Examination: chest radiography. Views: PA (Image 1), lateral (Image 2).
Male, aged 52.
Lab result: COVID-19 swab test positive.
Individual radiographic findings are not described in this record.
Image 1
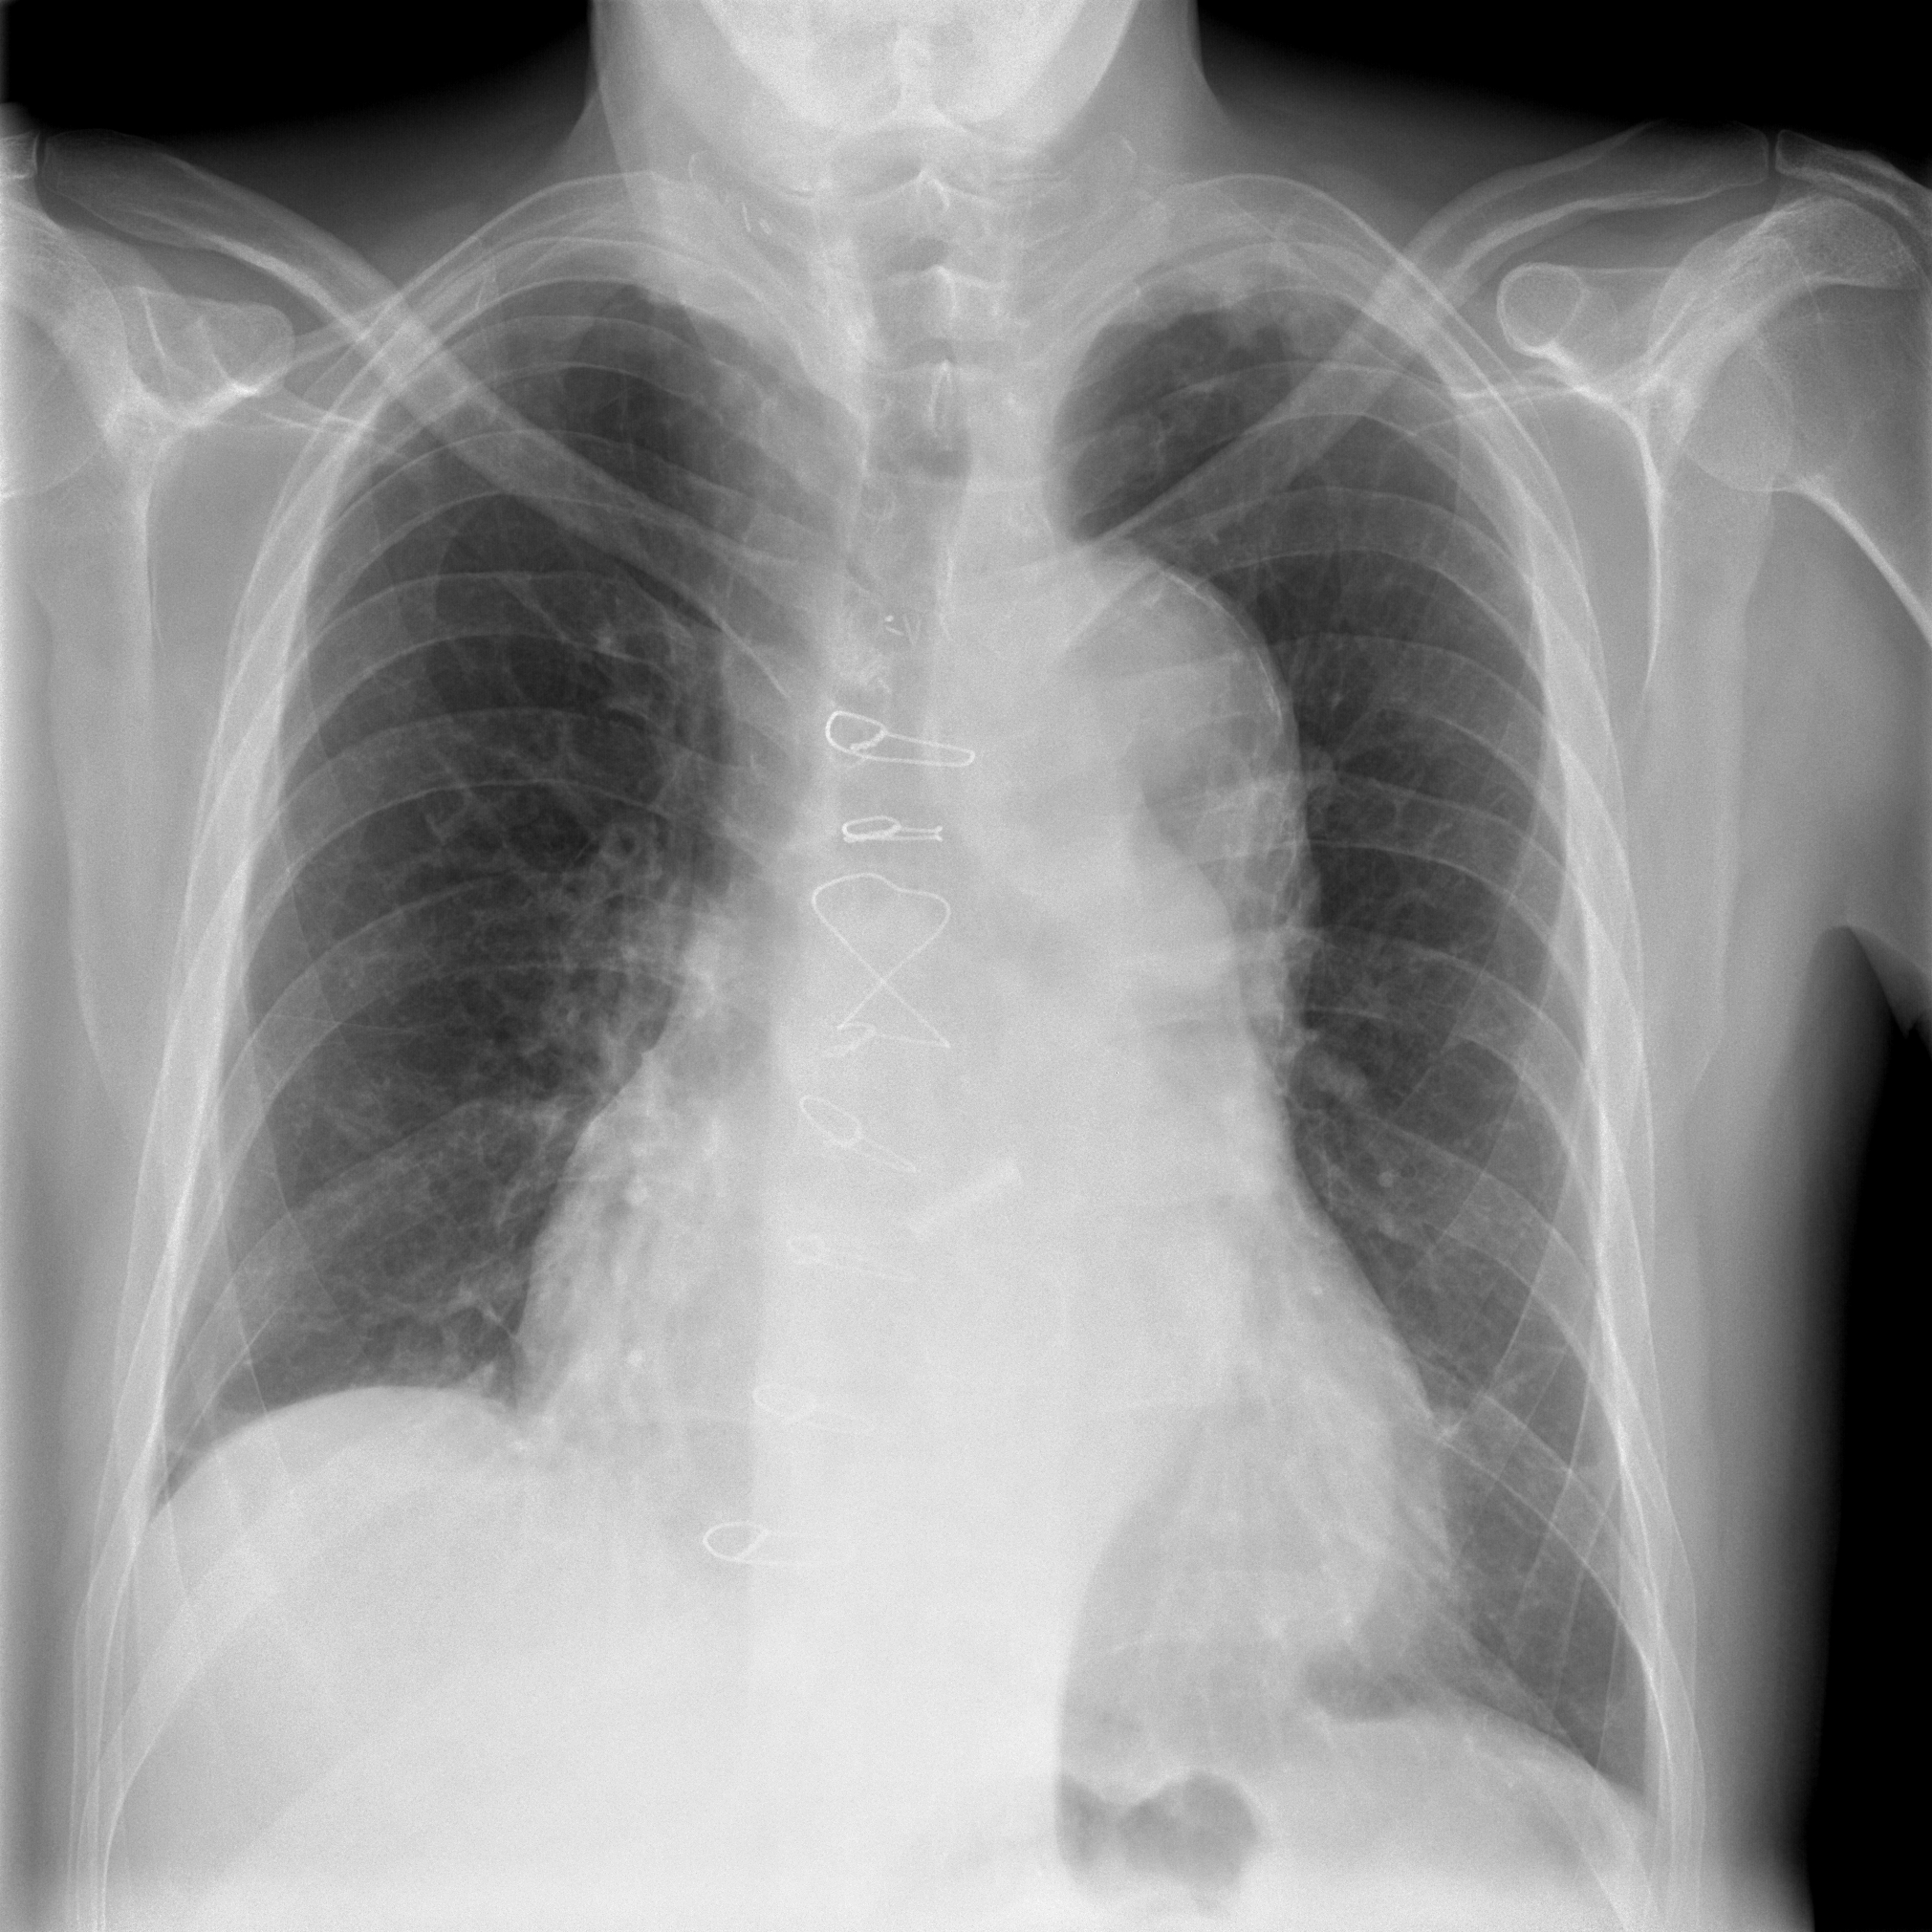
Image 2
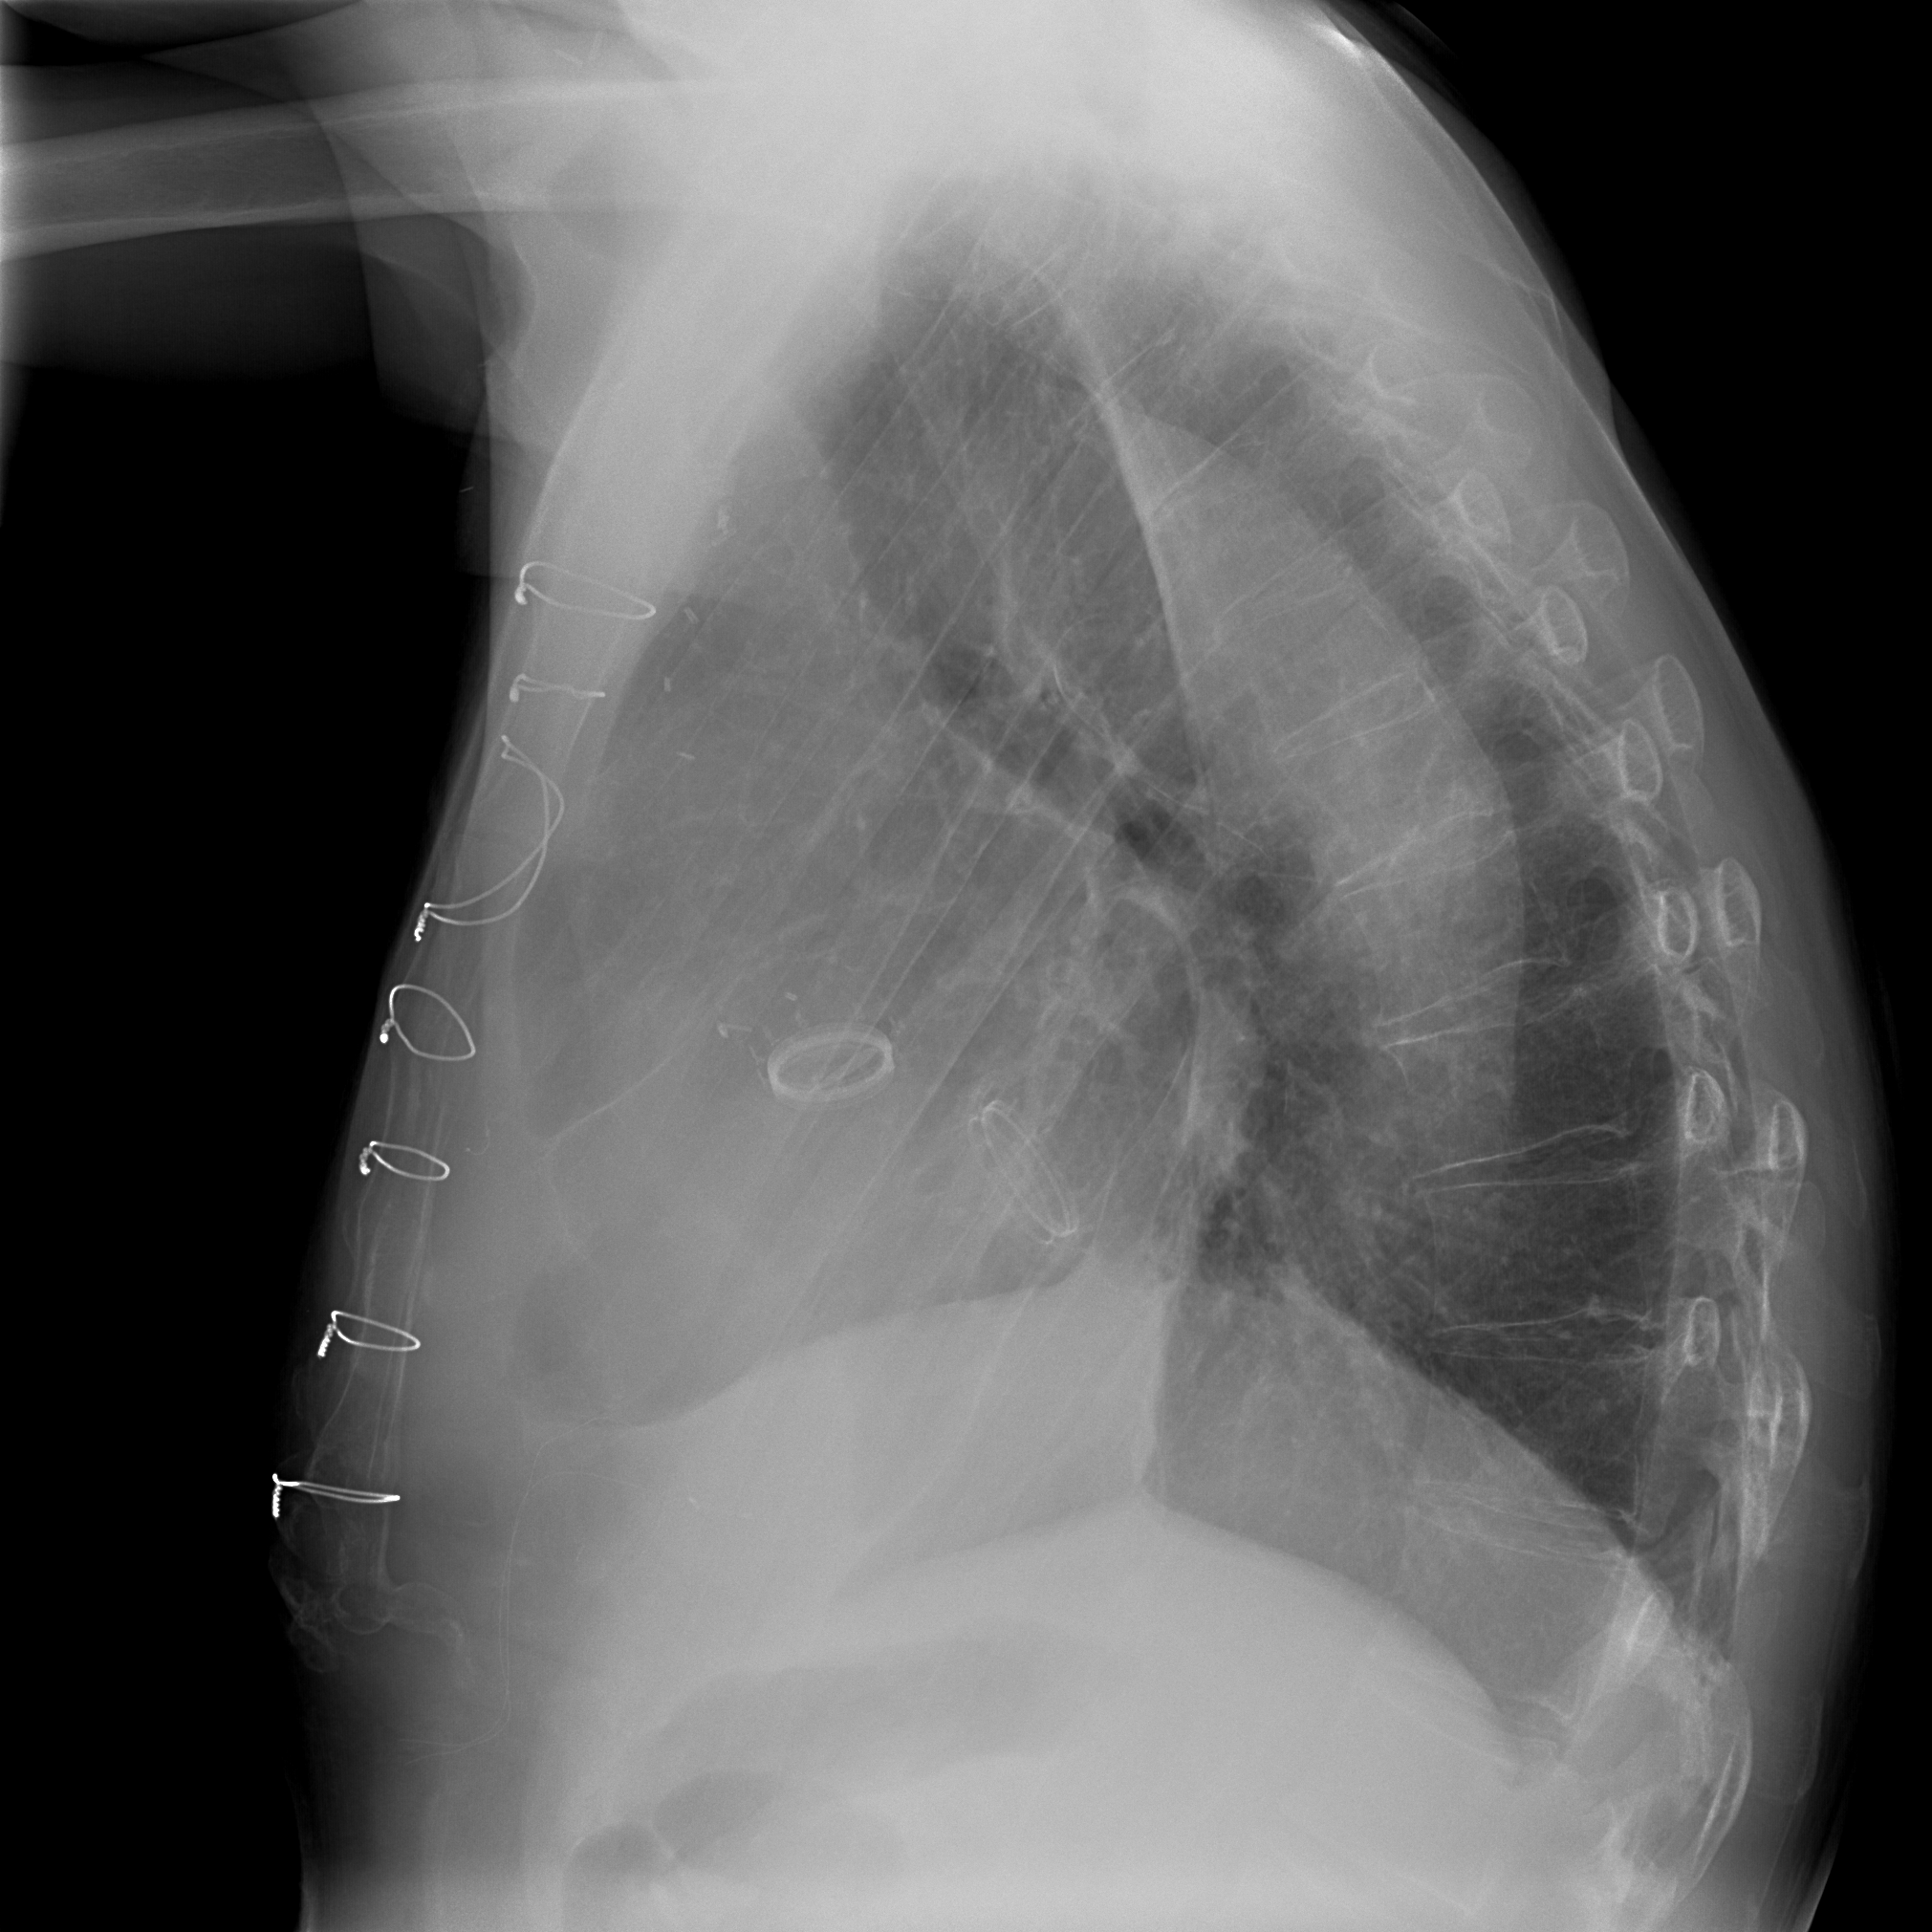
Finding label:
No apparent lung finding recorded.